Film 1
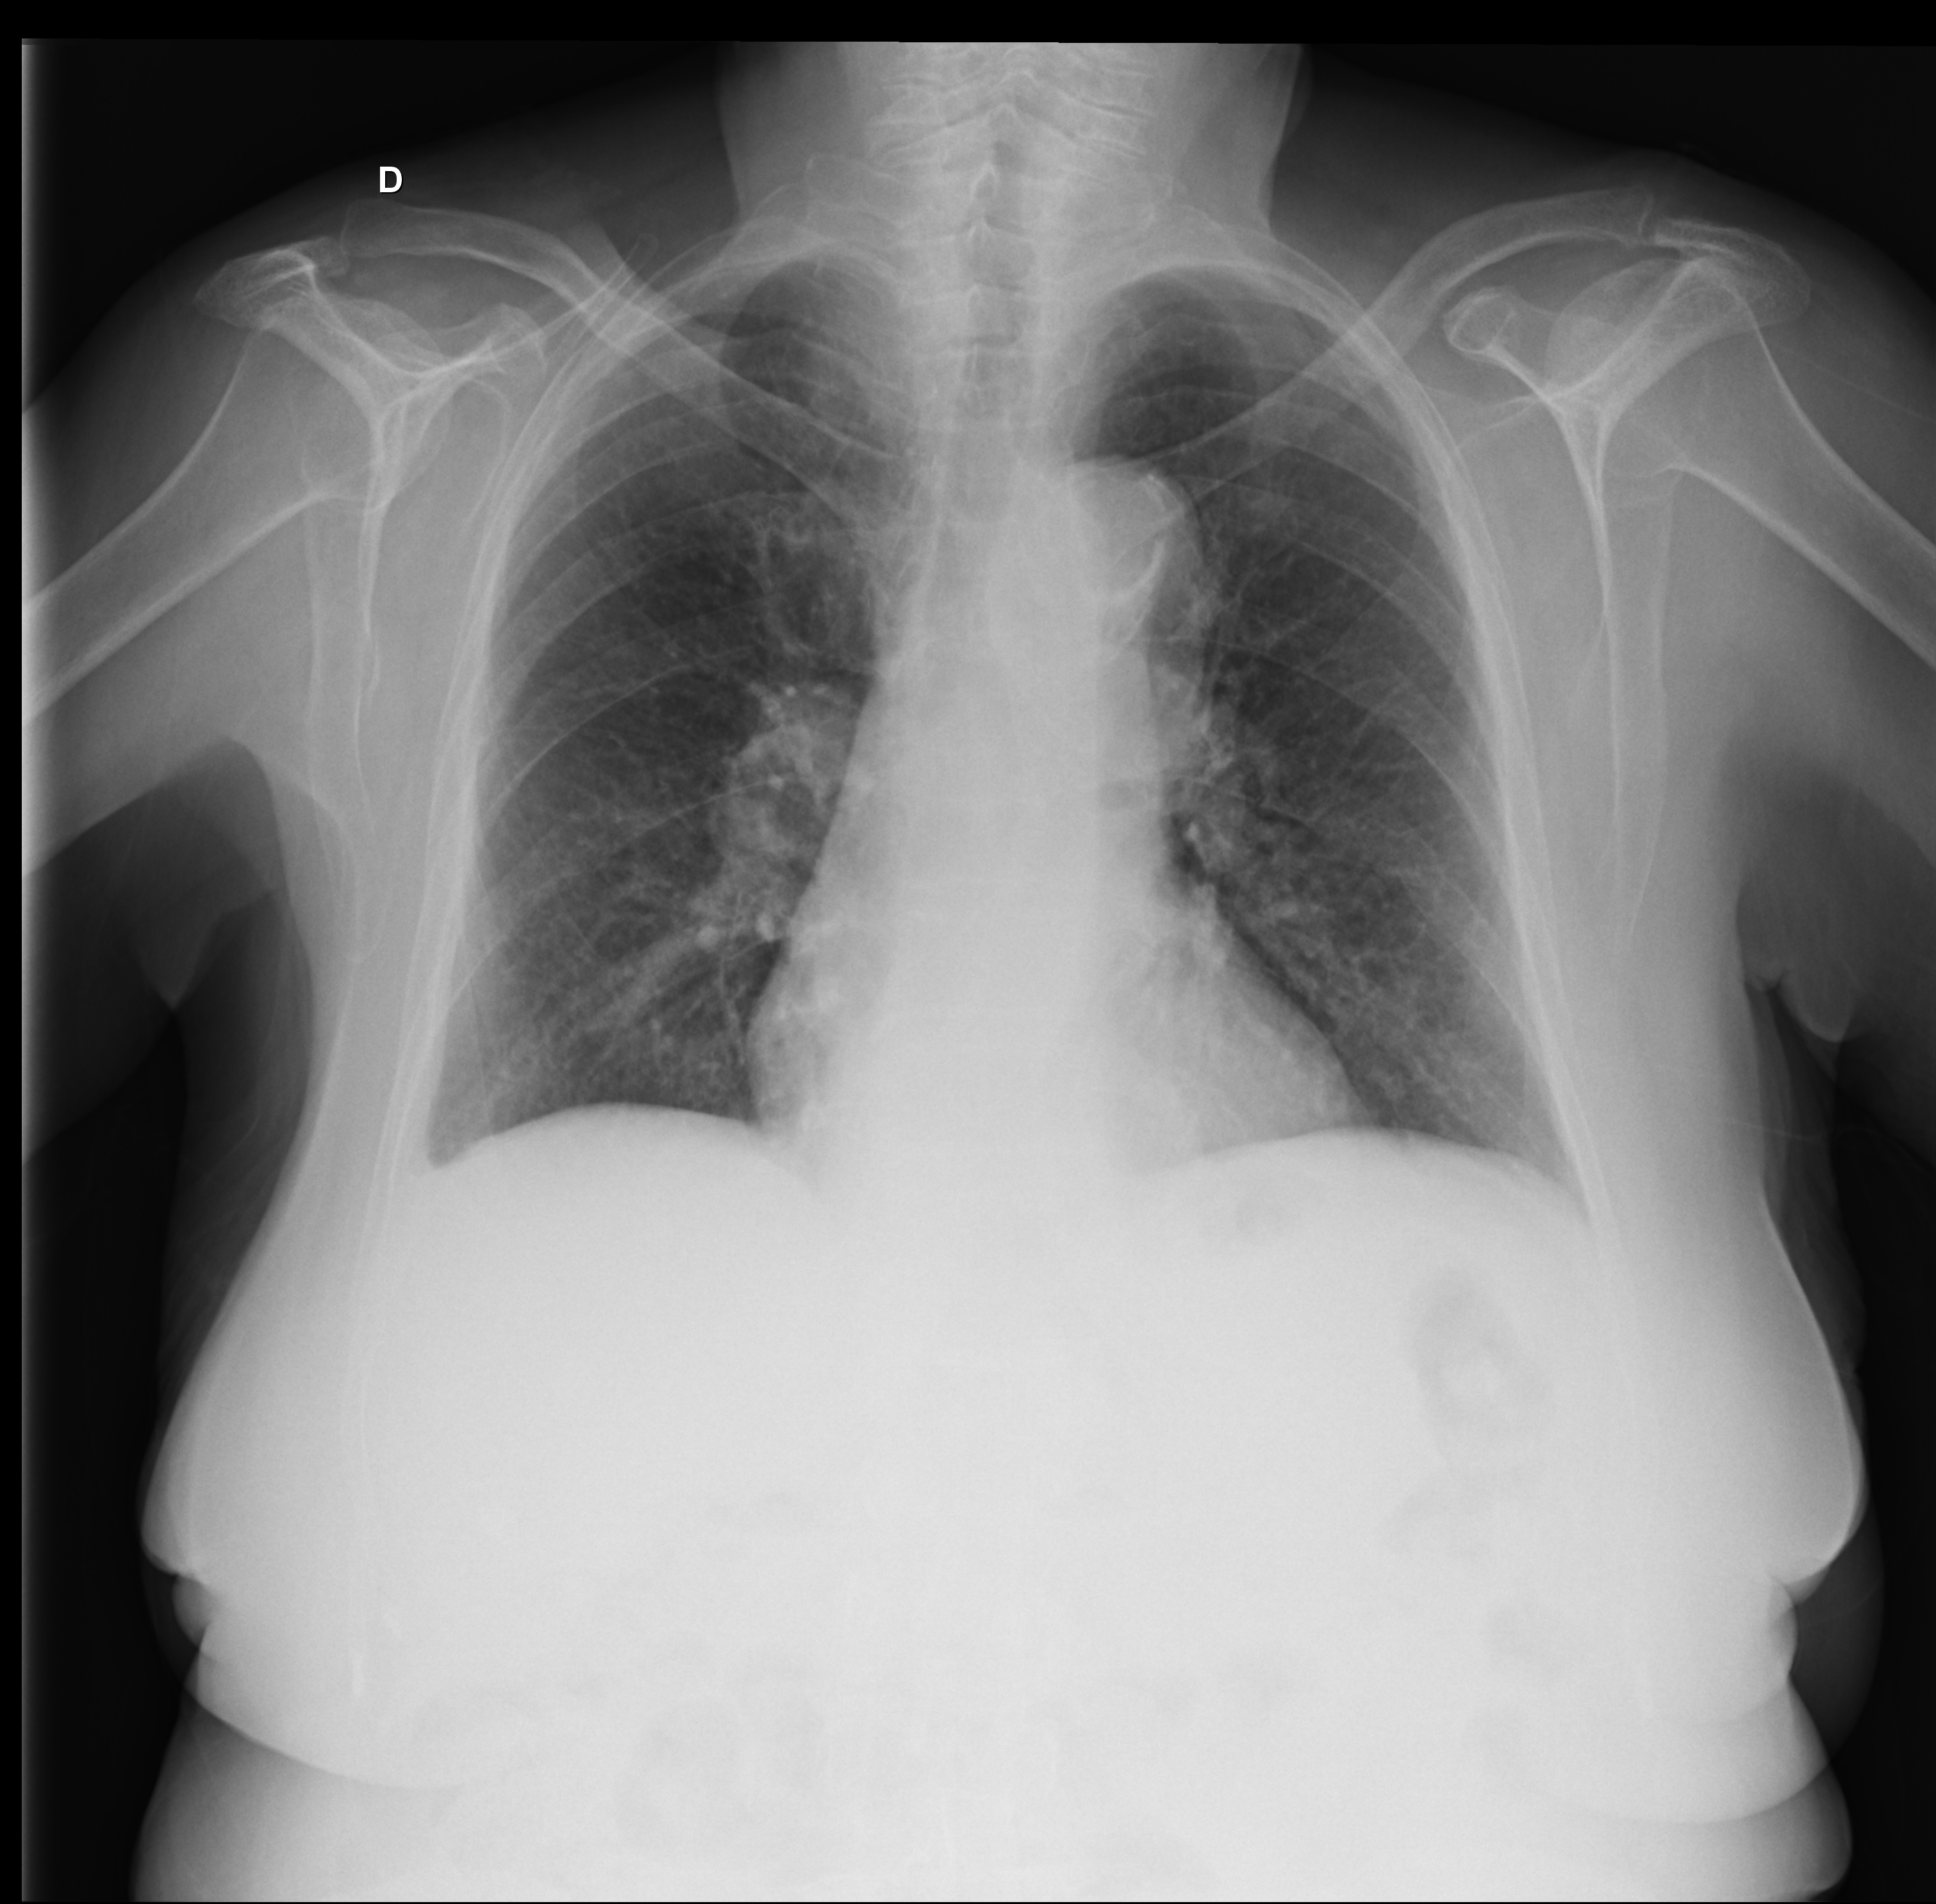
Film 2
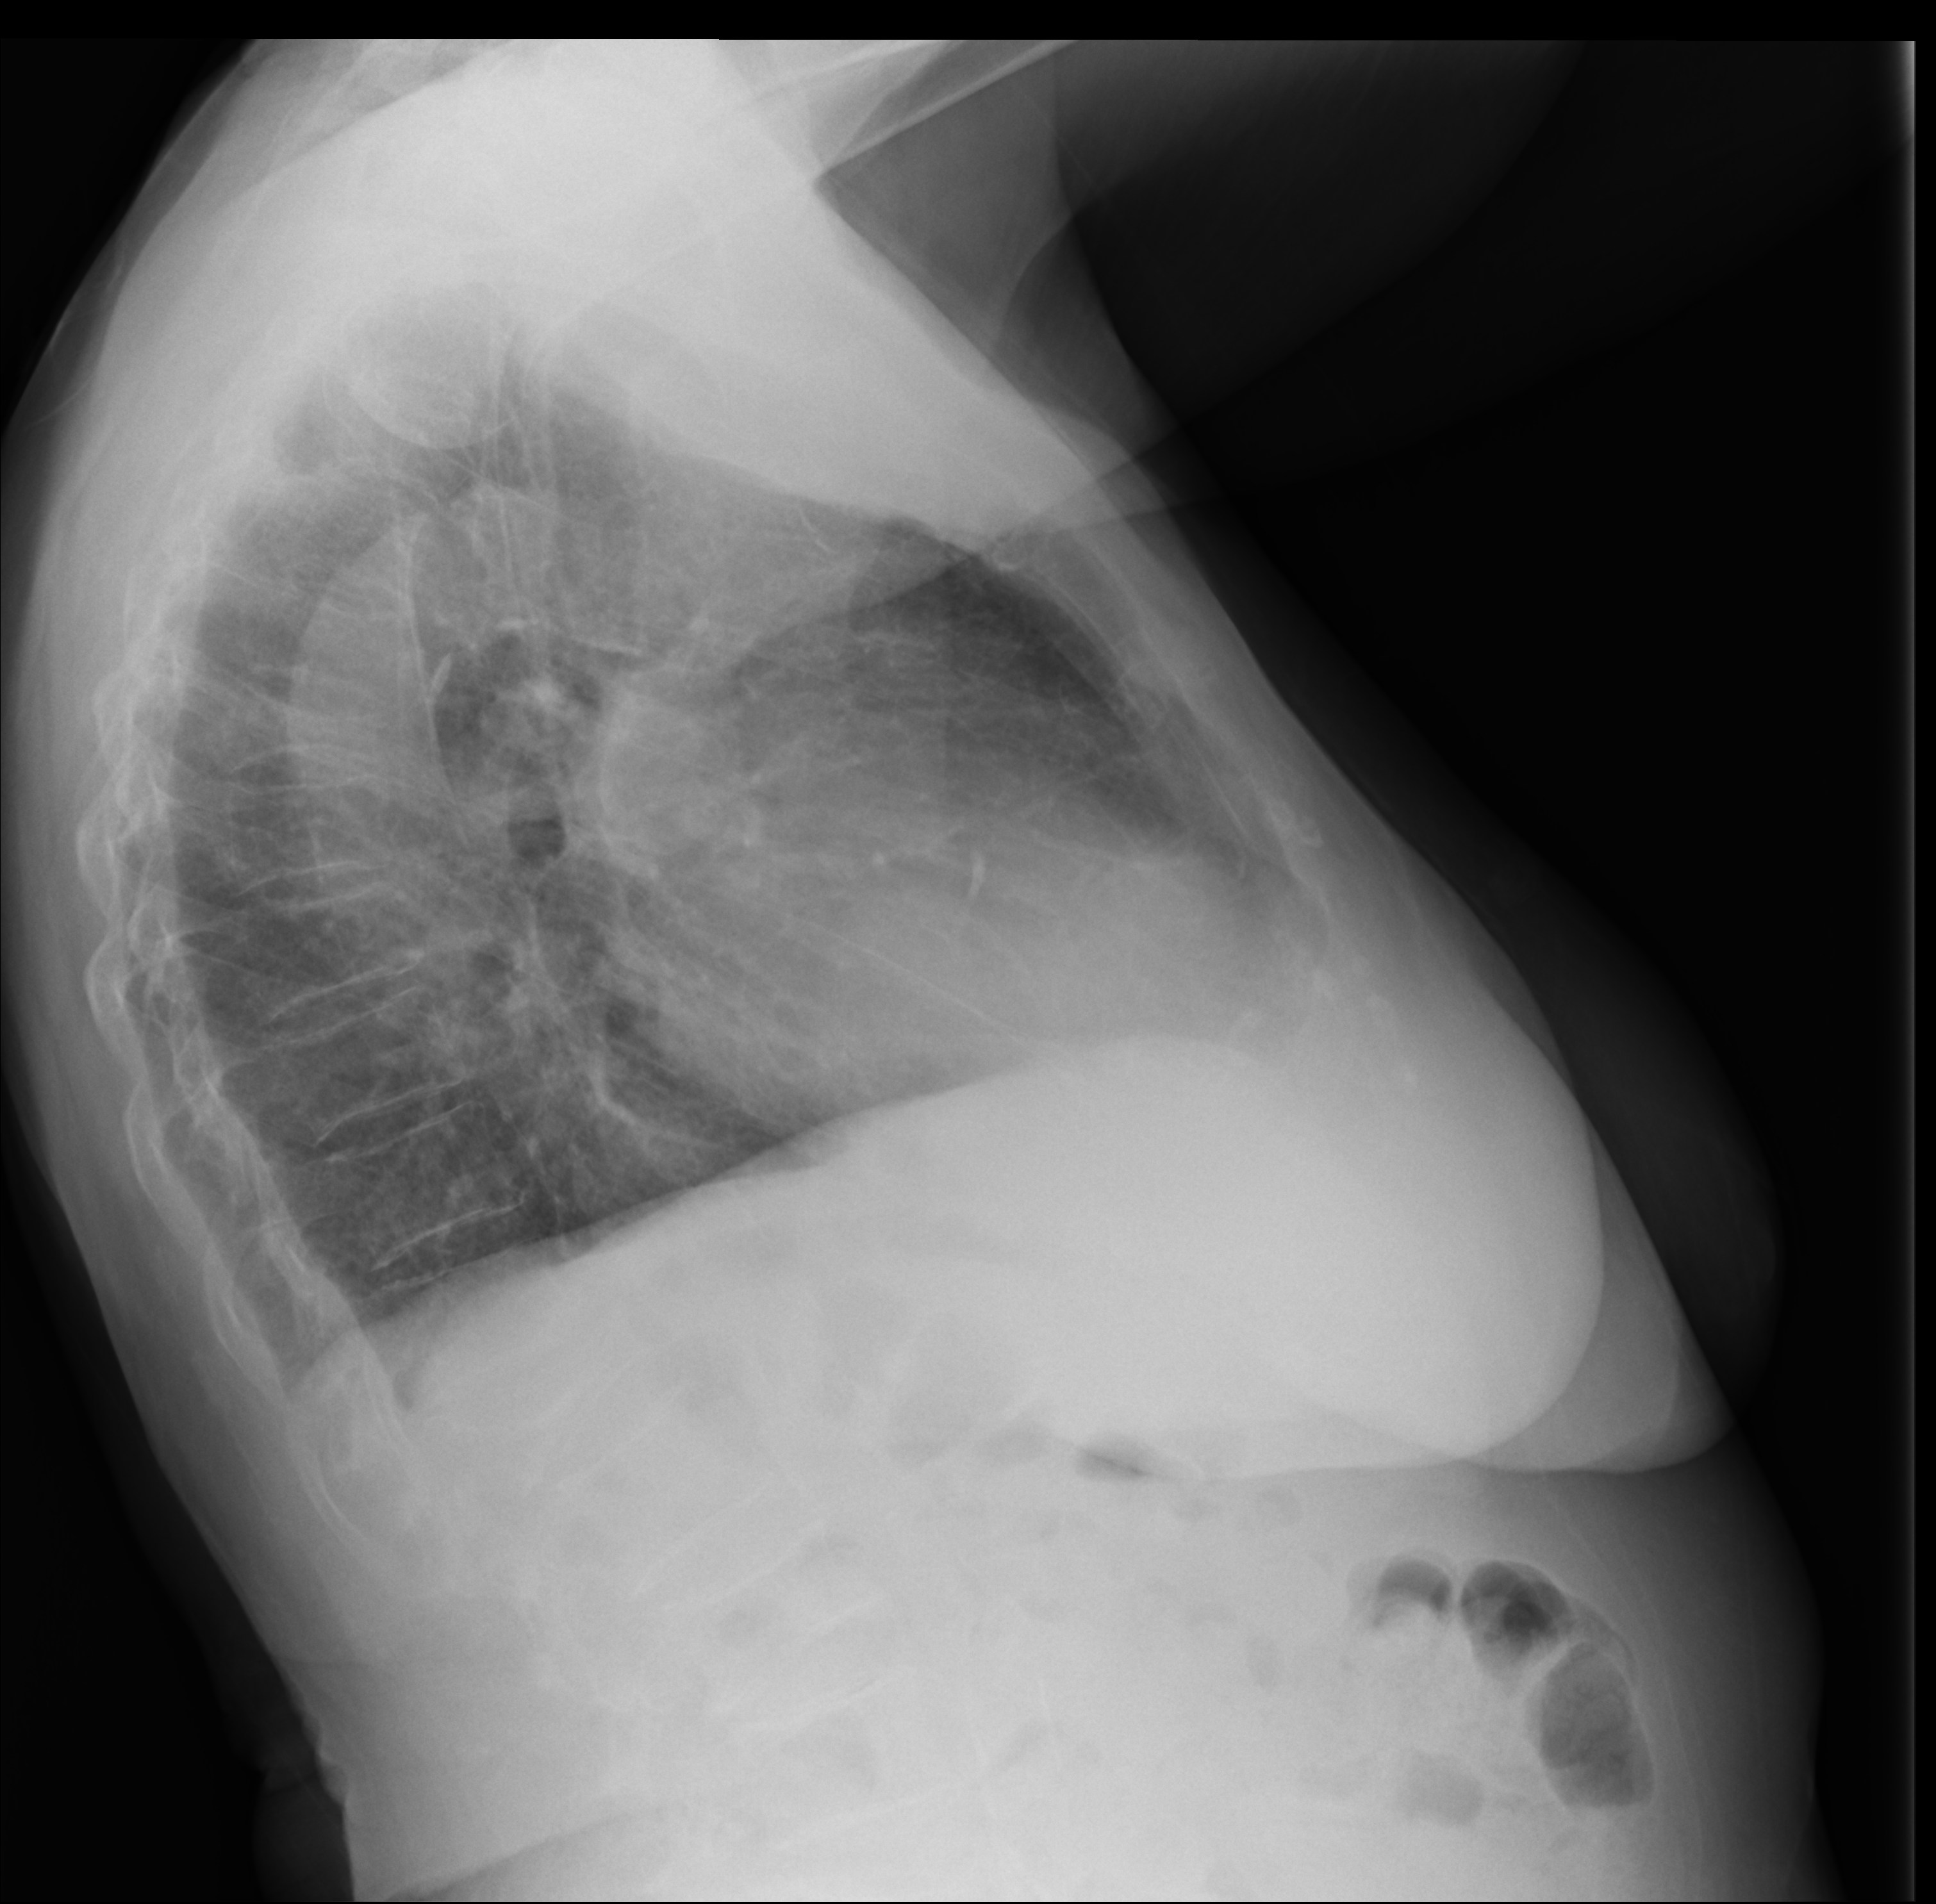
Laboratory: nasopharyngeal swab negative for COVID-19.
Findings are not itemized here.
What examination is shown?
Two chest films of the same patient: PA (Film 1), lateral (Film 2).
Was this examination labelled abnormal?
No. The examination was labelled as showing no apparent lung abnormality.